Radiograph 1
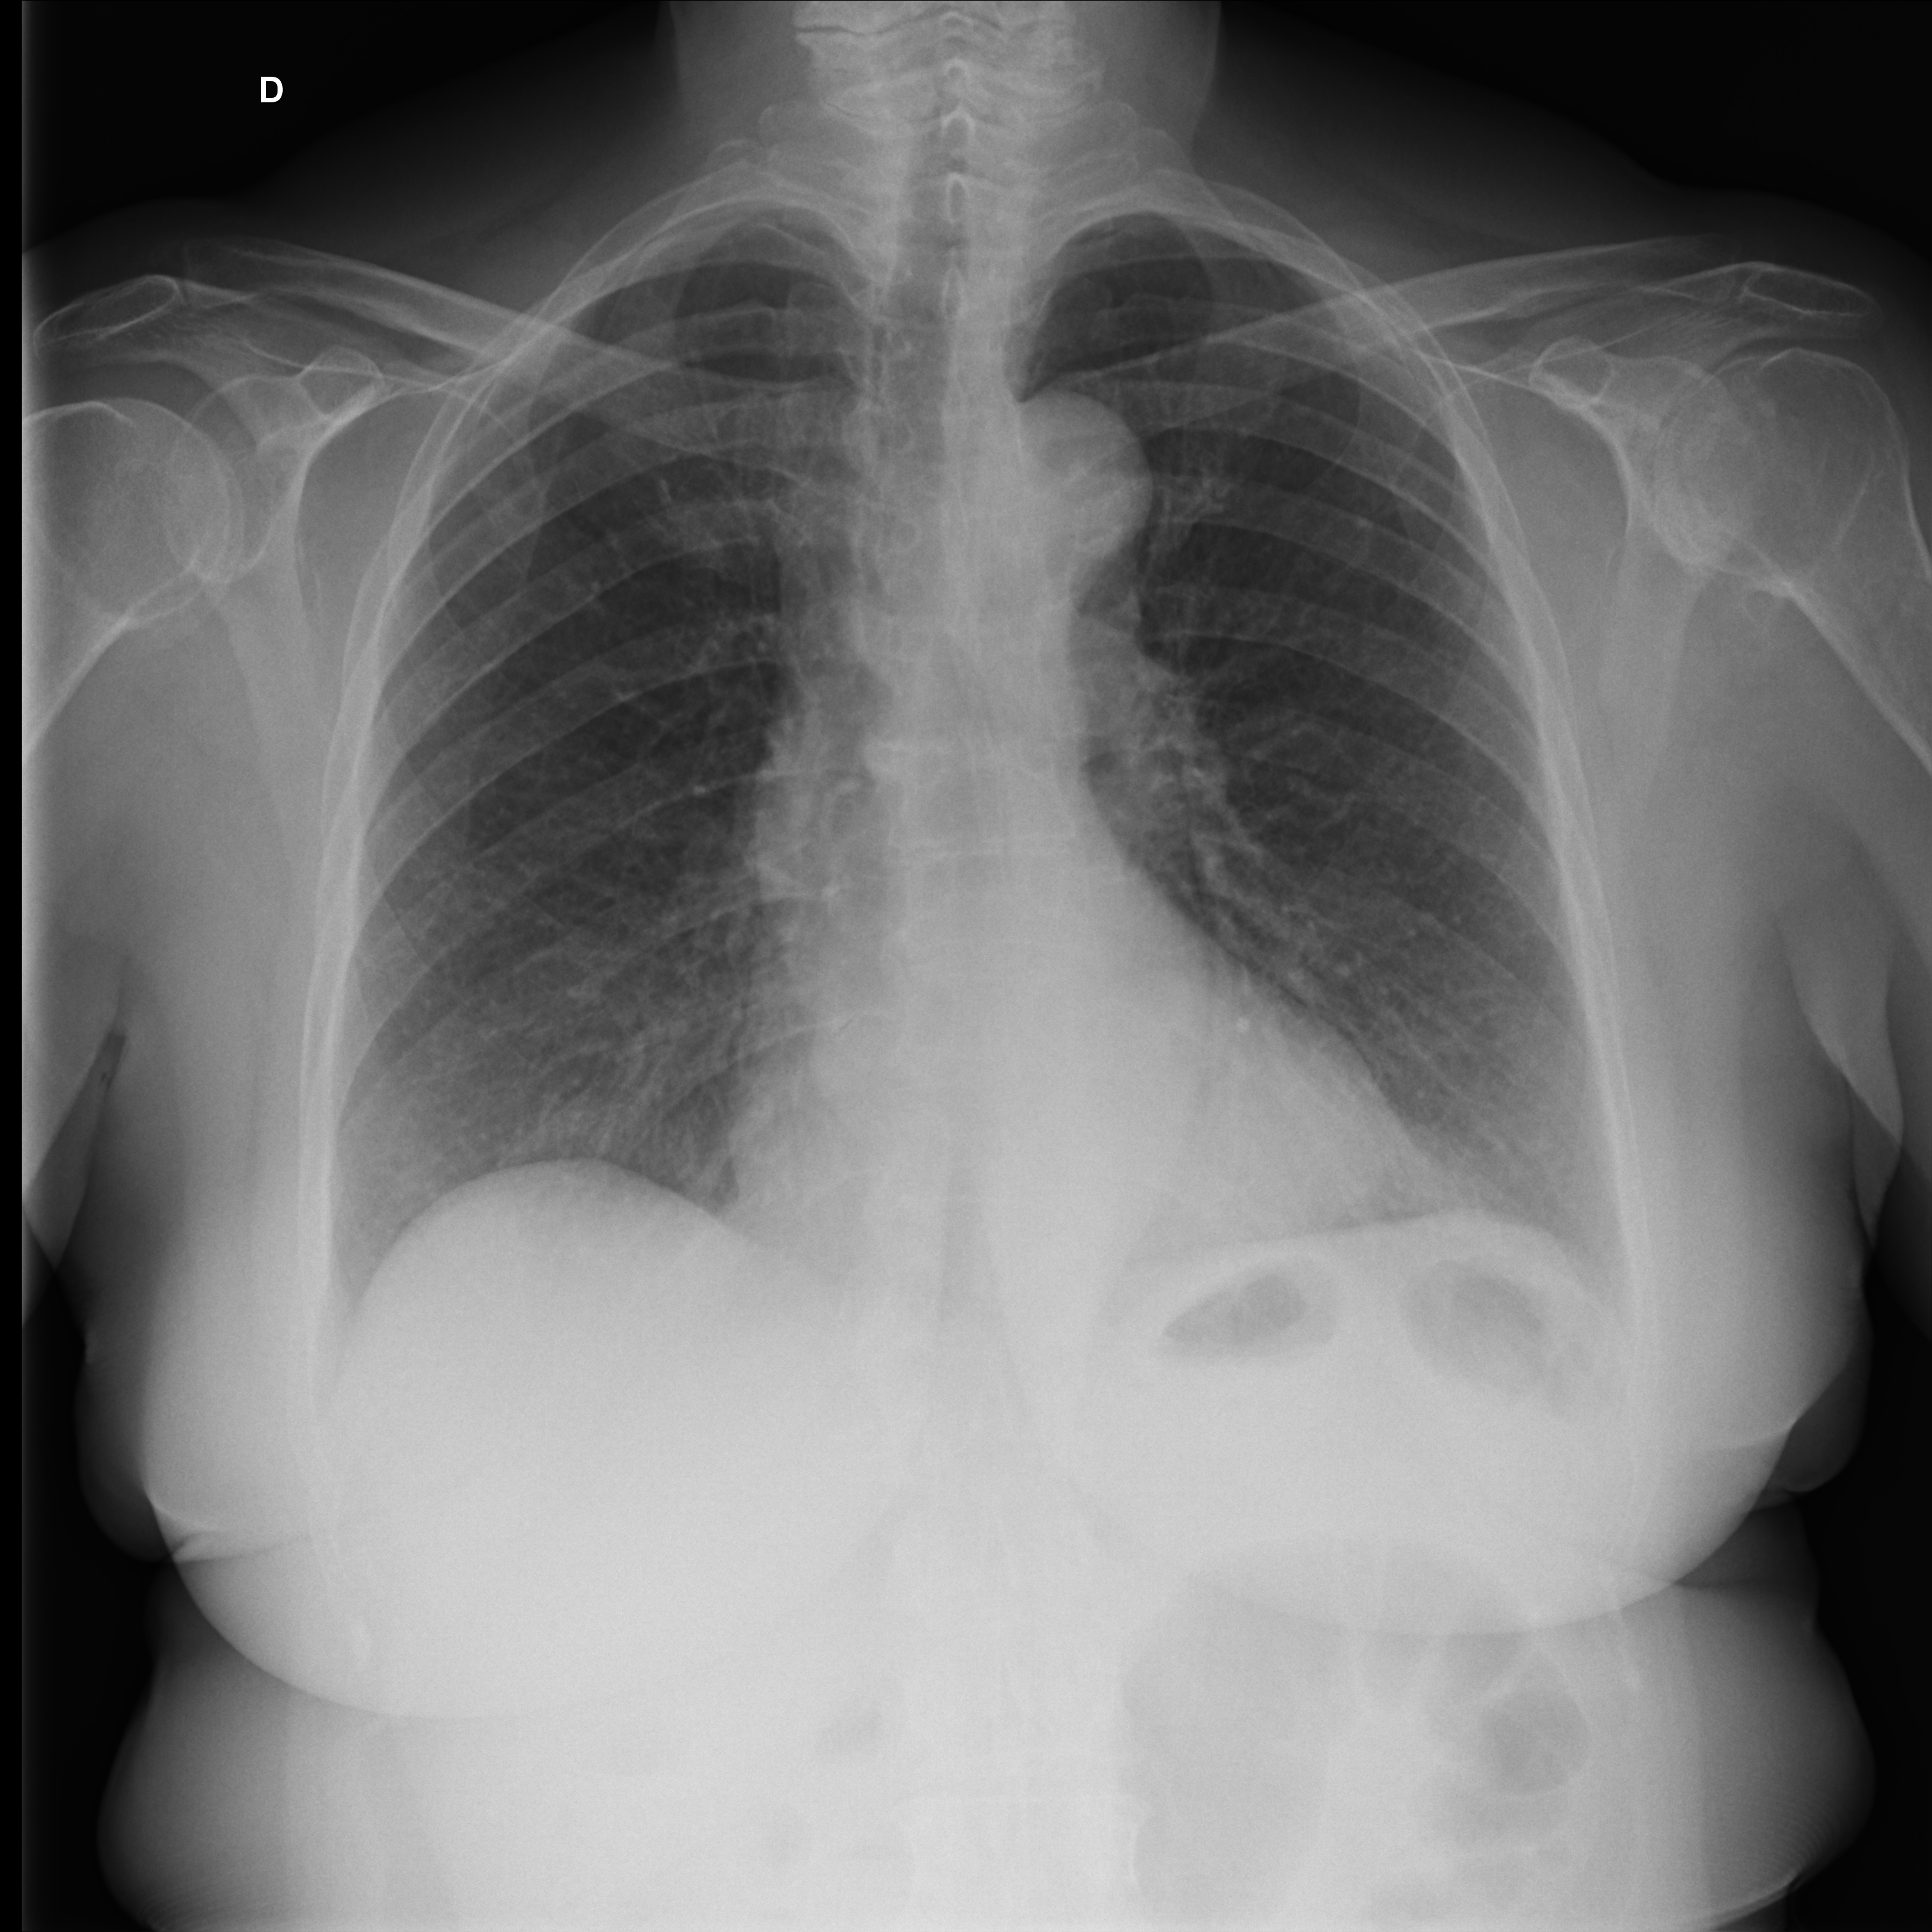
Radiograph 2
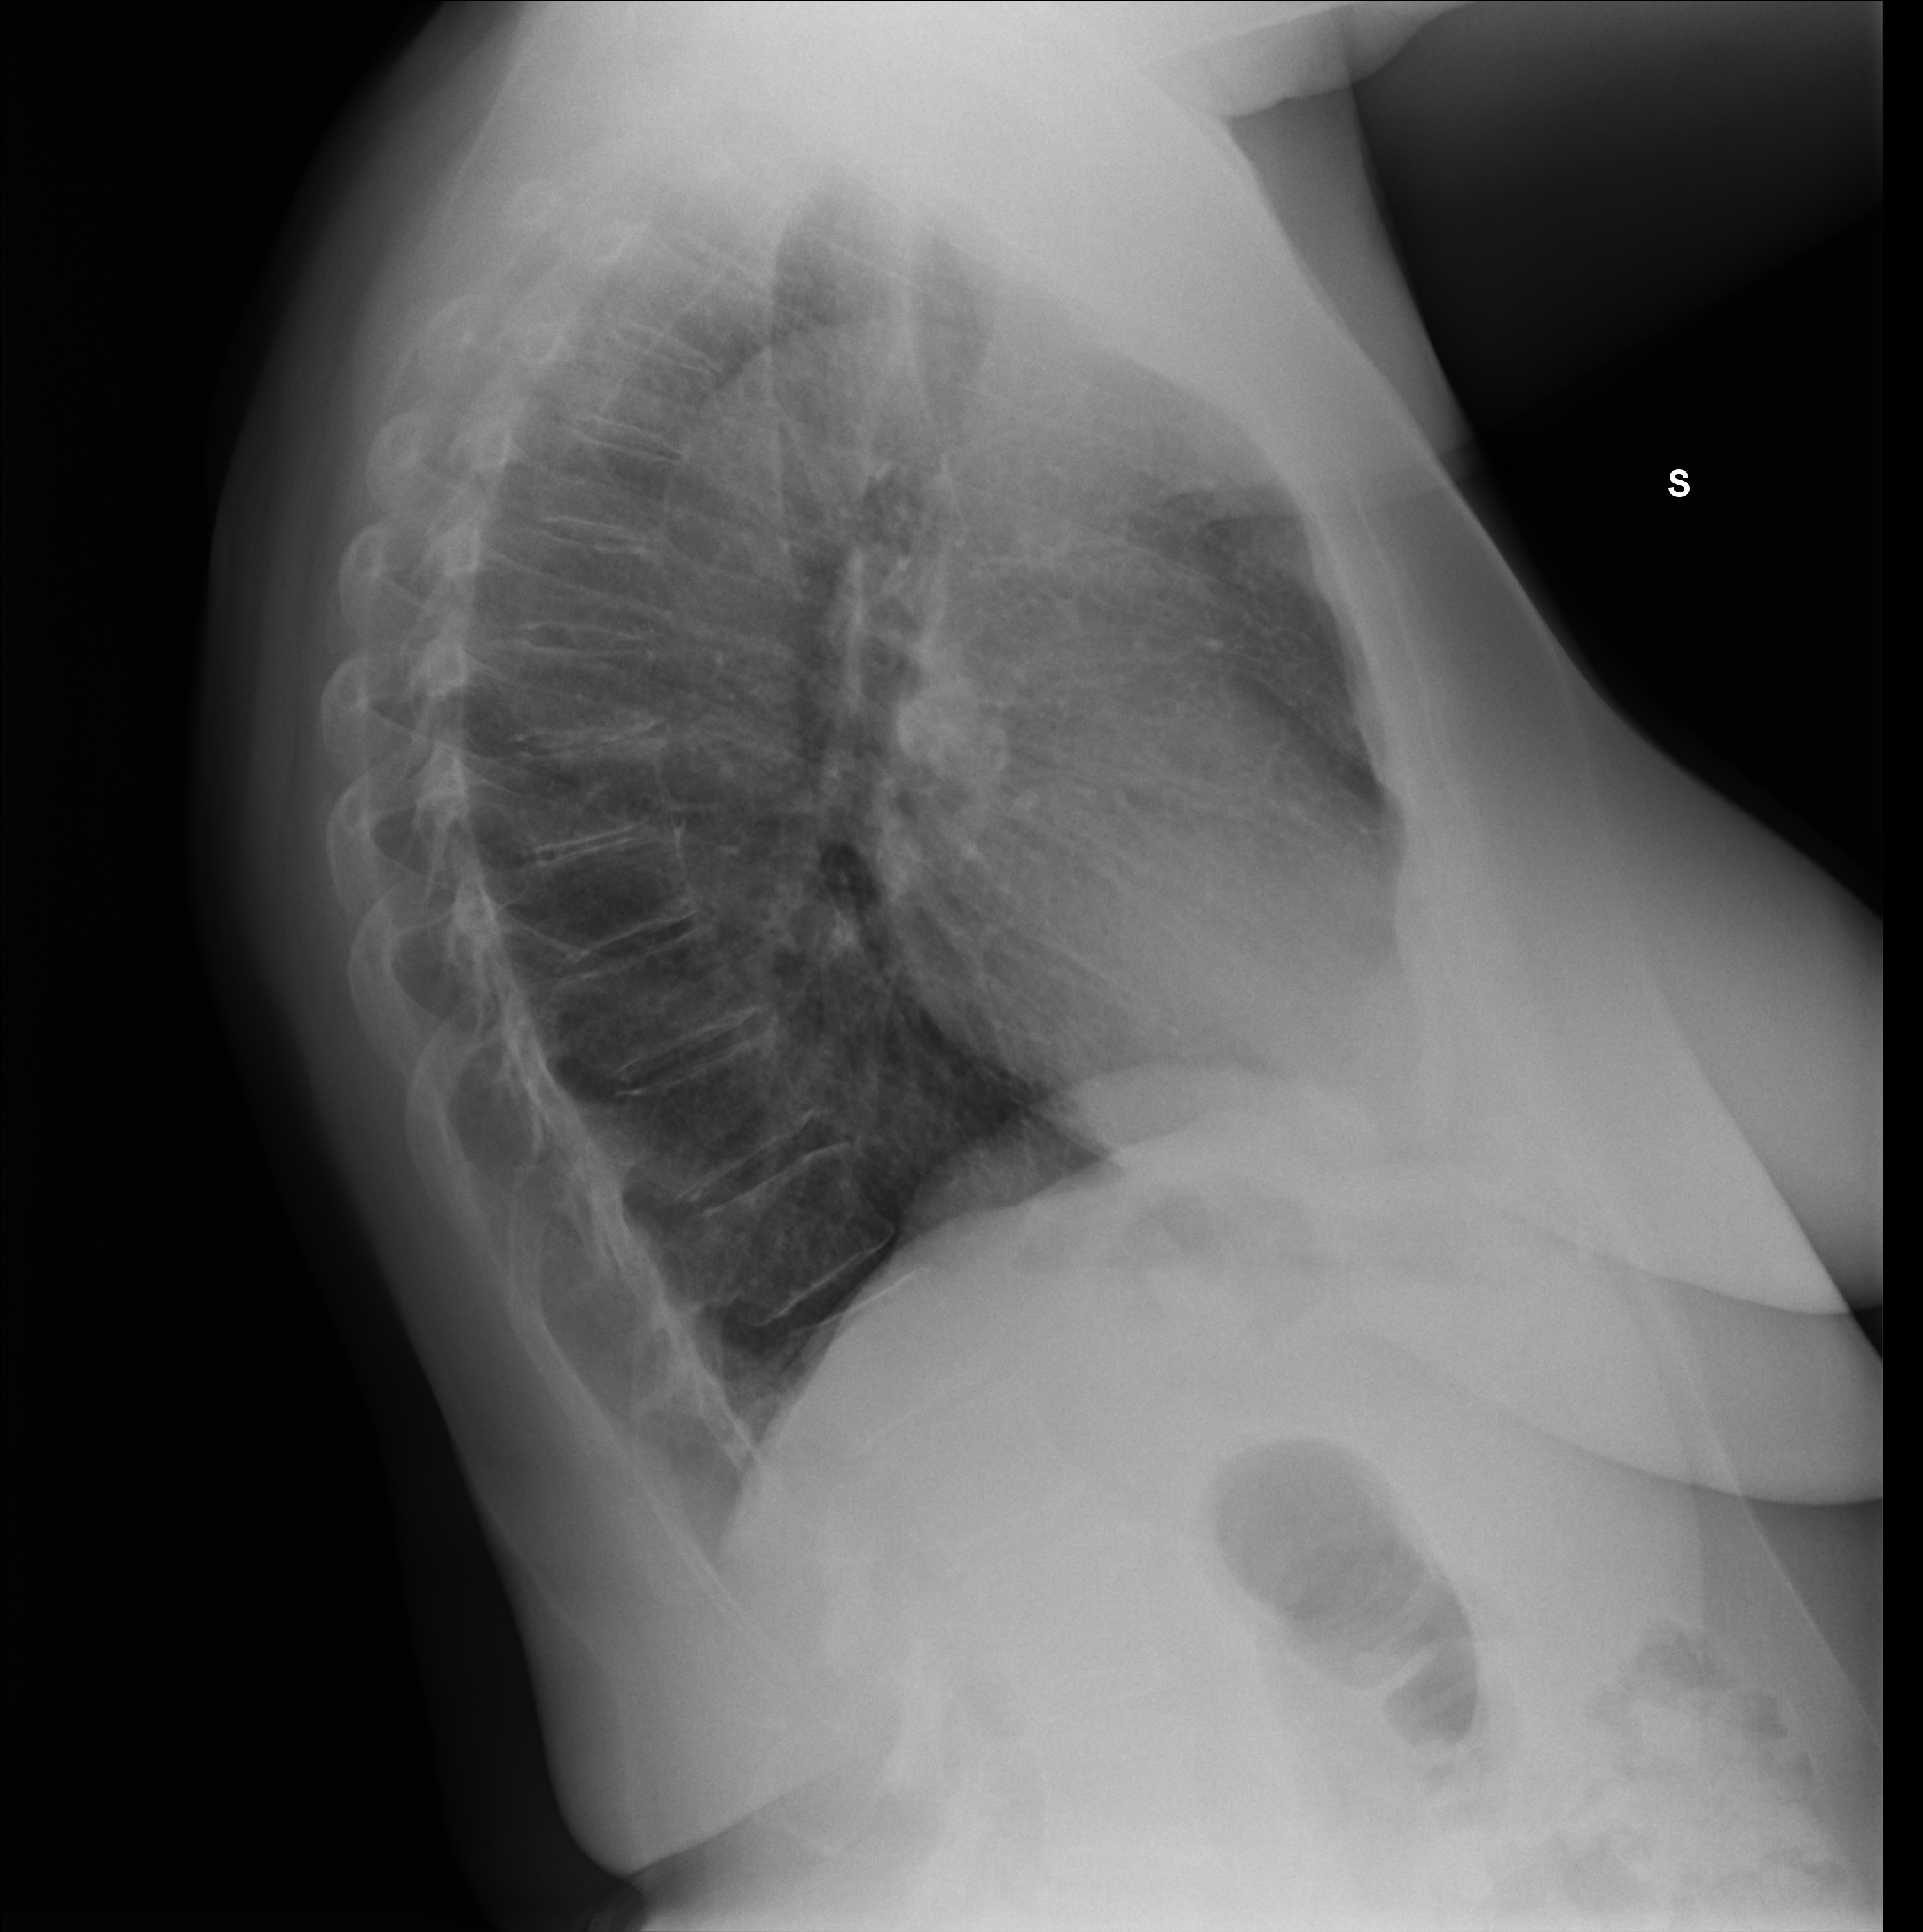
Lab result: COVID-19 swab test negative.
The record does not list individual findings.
Examination: chest radiography. Views: PA (Radiograph 1), lateral (Radiograph 2).
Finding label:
No apparent lung pathology.